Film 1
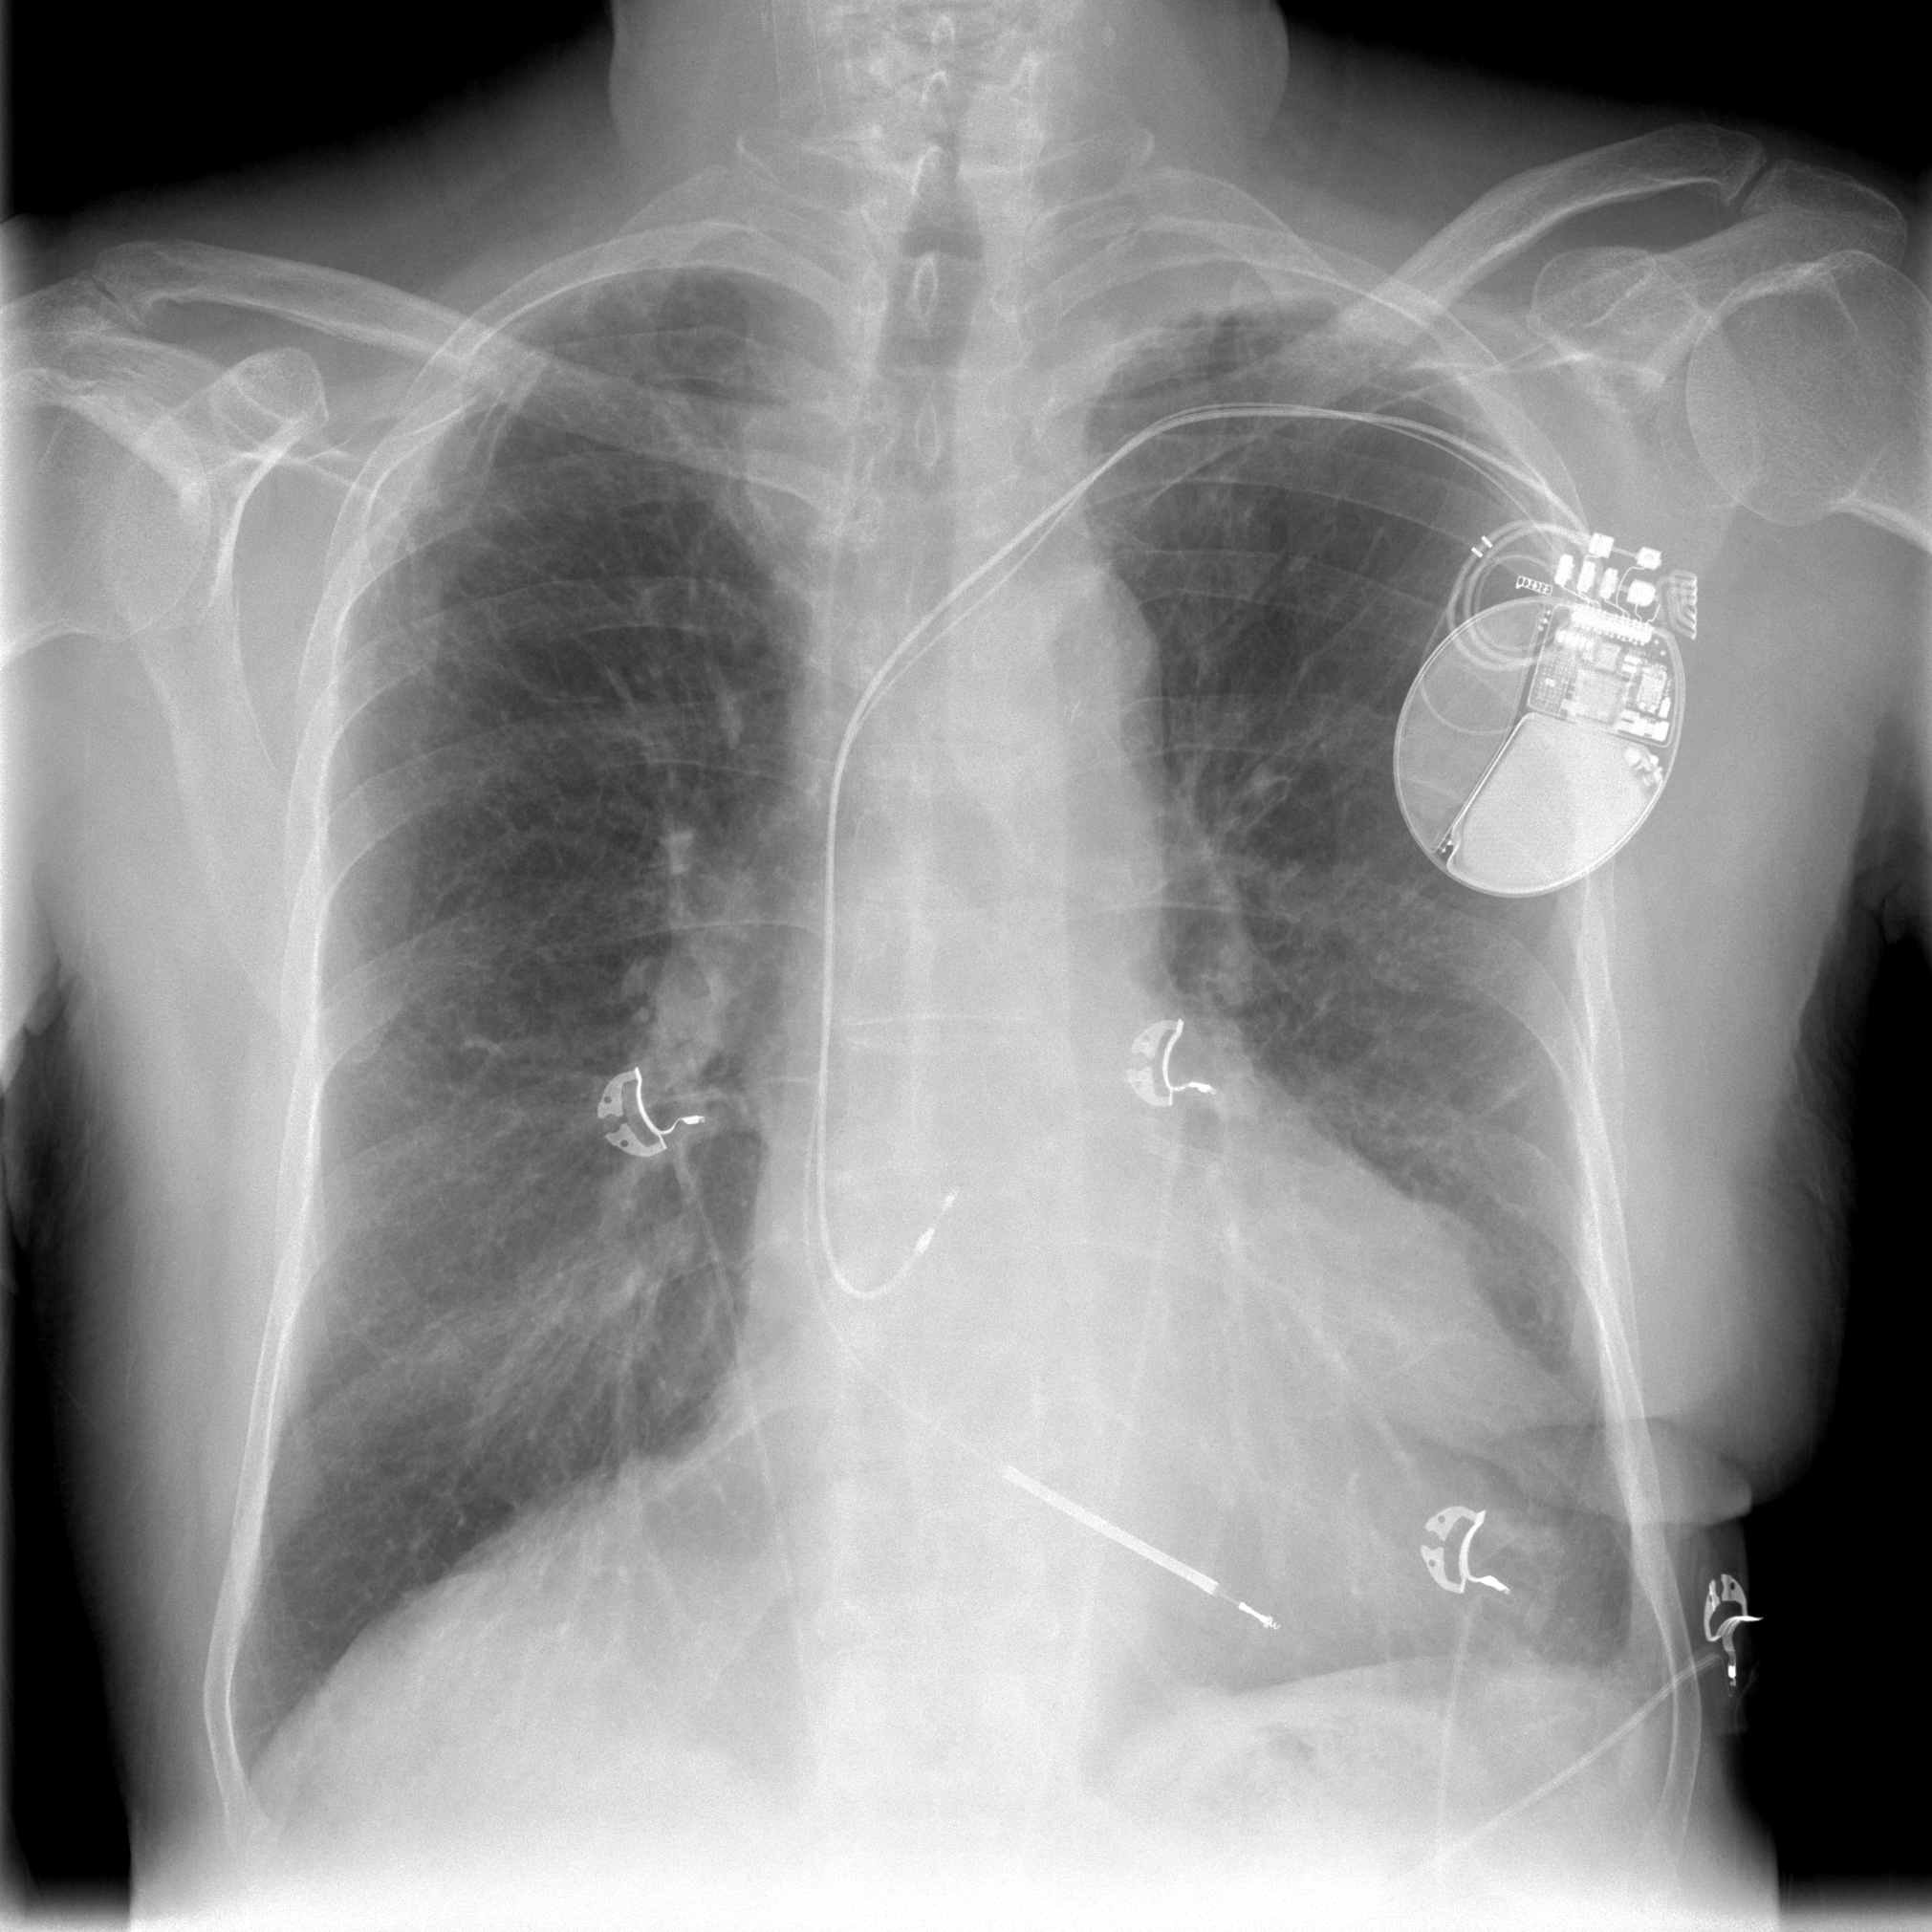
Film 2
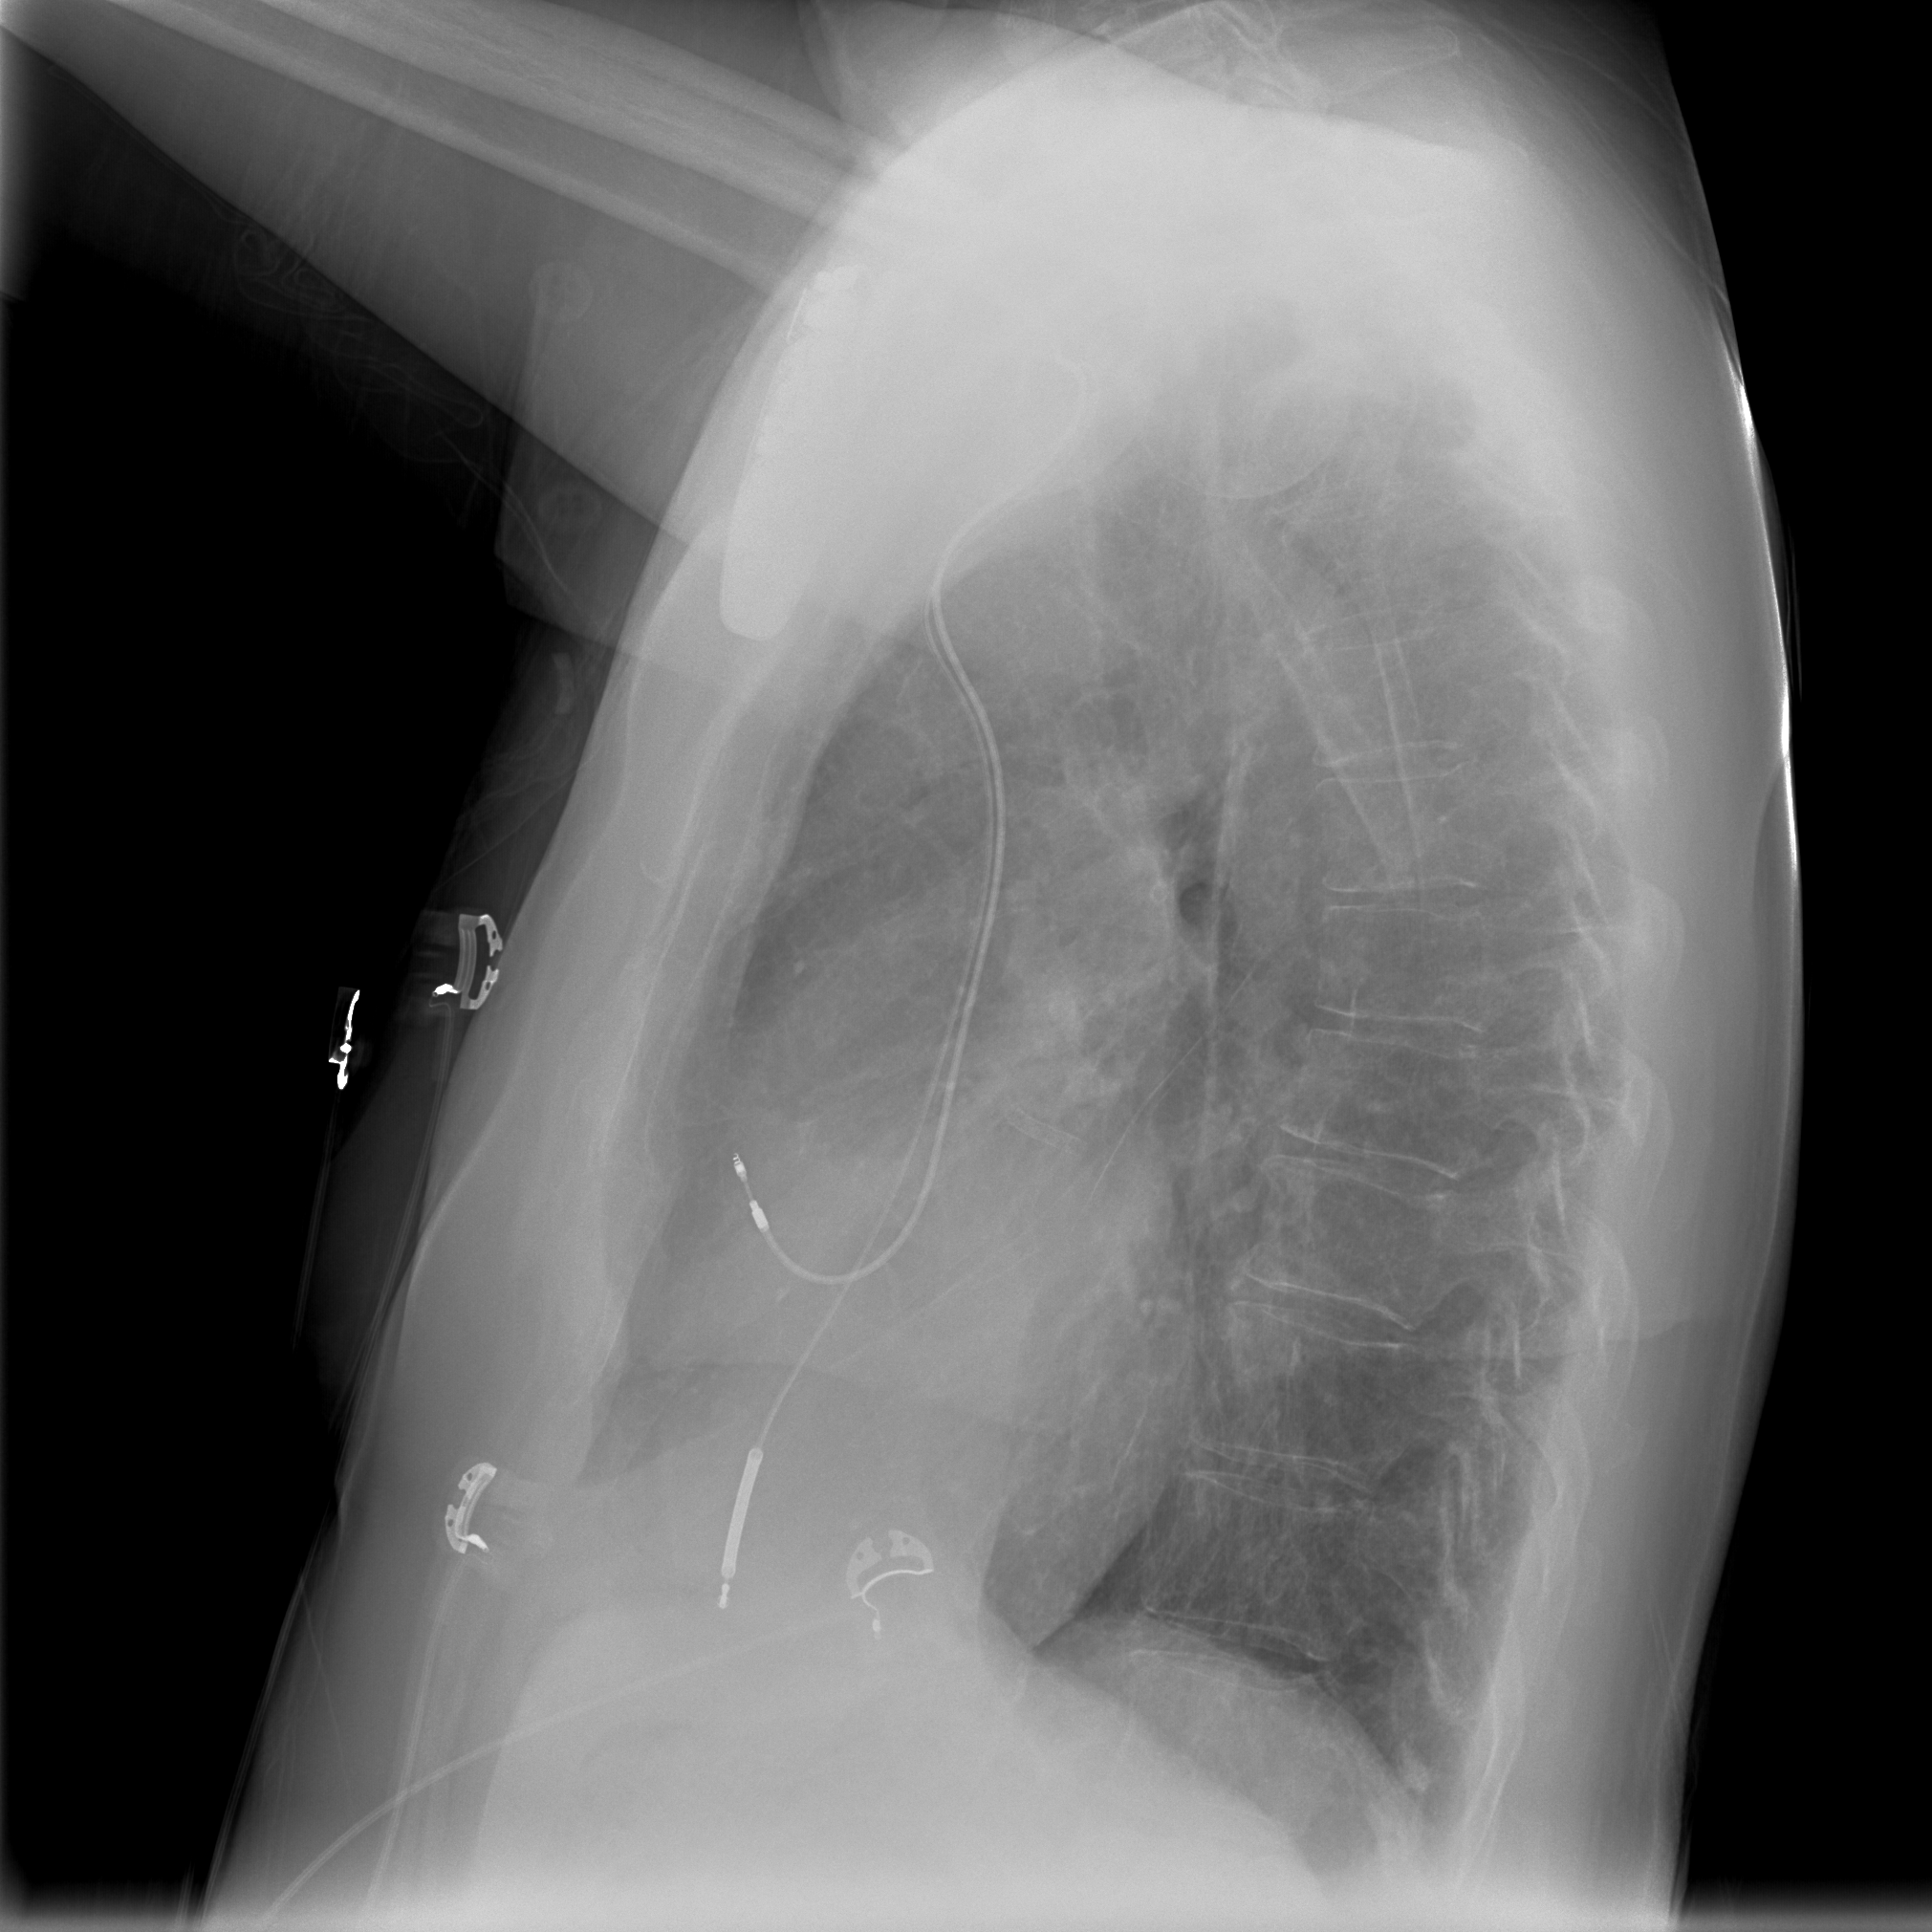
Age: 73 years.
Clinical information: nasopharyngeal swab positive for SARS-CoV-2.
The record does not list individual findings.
{
  "study": "CXR",
  "view": "PA (Film 1), lateral (Film 2)",
  "patient_sex": "male",
  "finding_label": "no apparent lung pathology"
}